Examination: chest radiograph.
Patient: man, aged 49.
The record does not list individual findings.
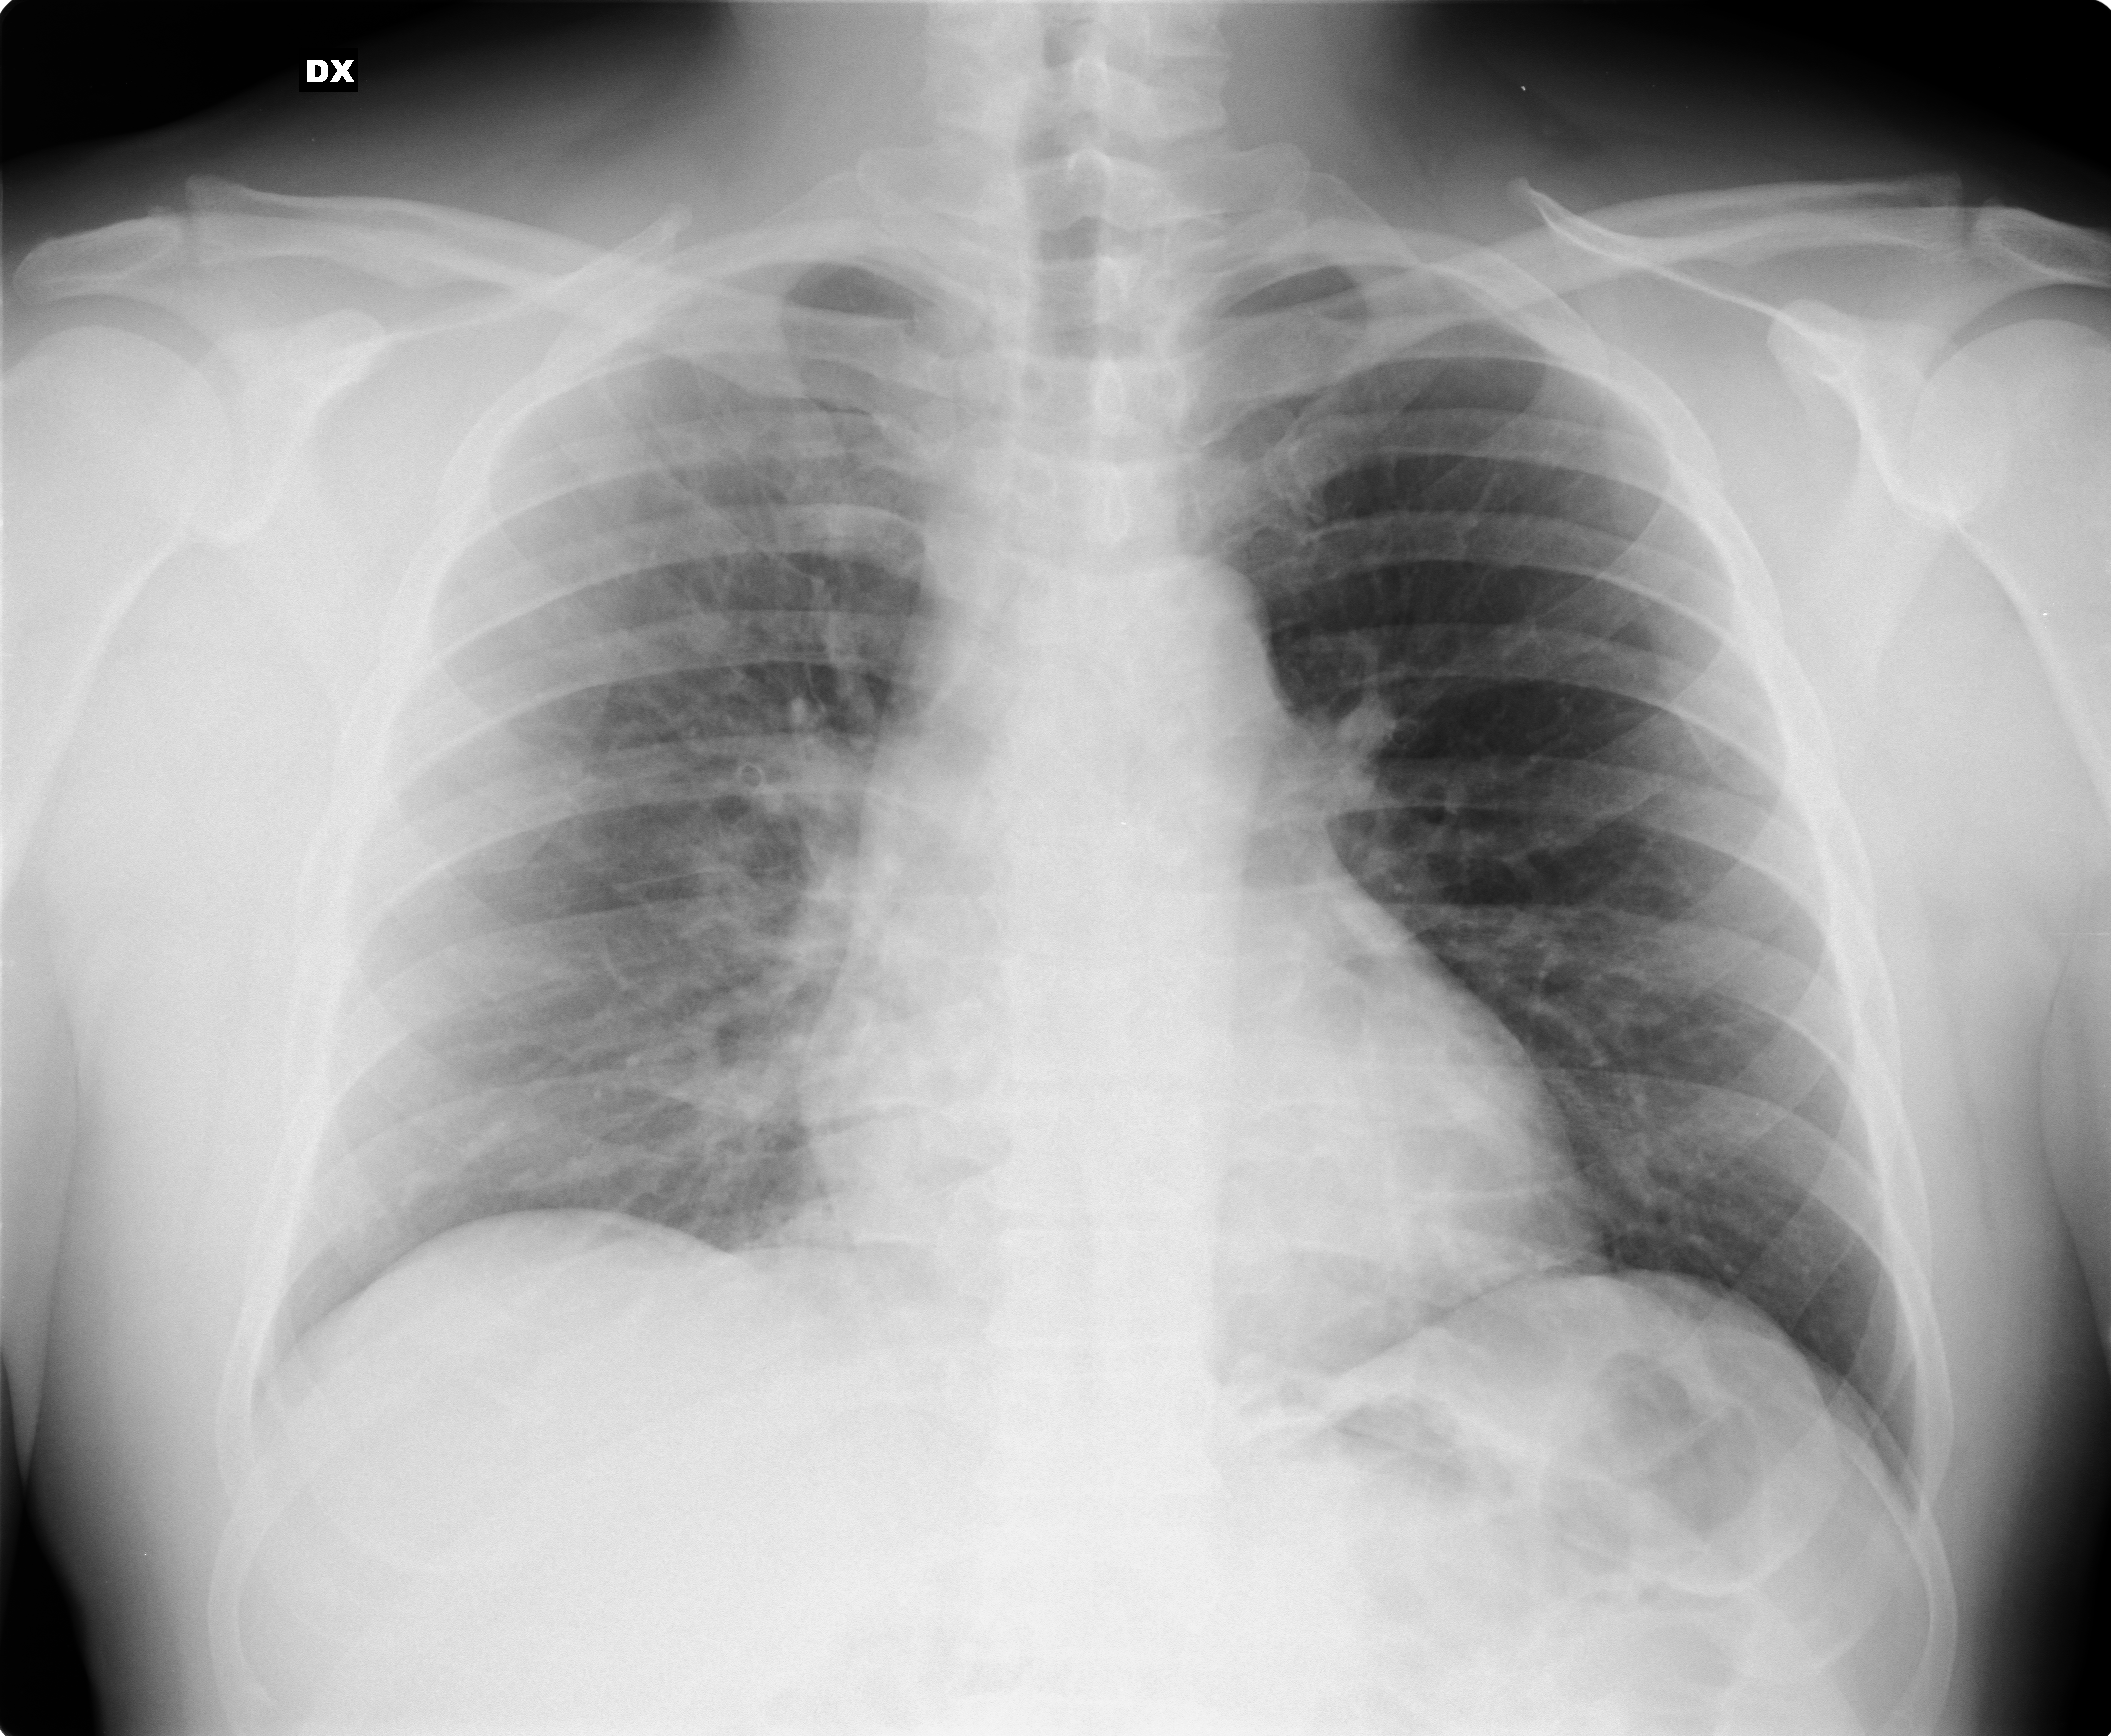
A nasopharyngeal swab confirmed SARS-CoV-2 infection in this patient.
Radiologists classed the examination as showing no apparent lung pathology.